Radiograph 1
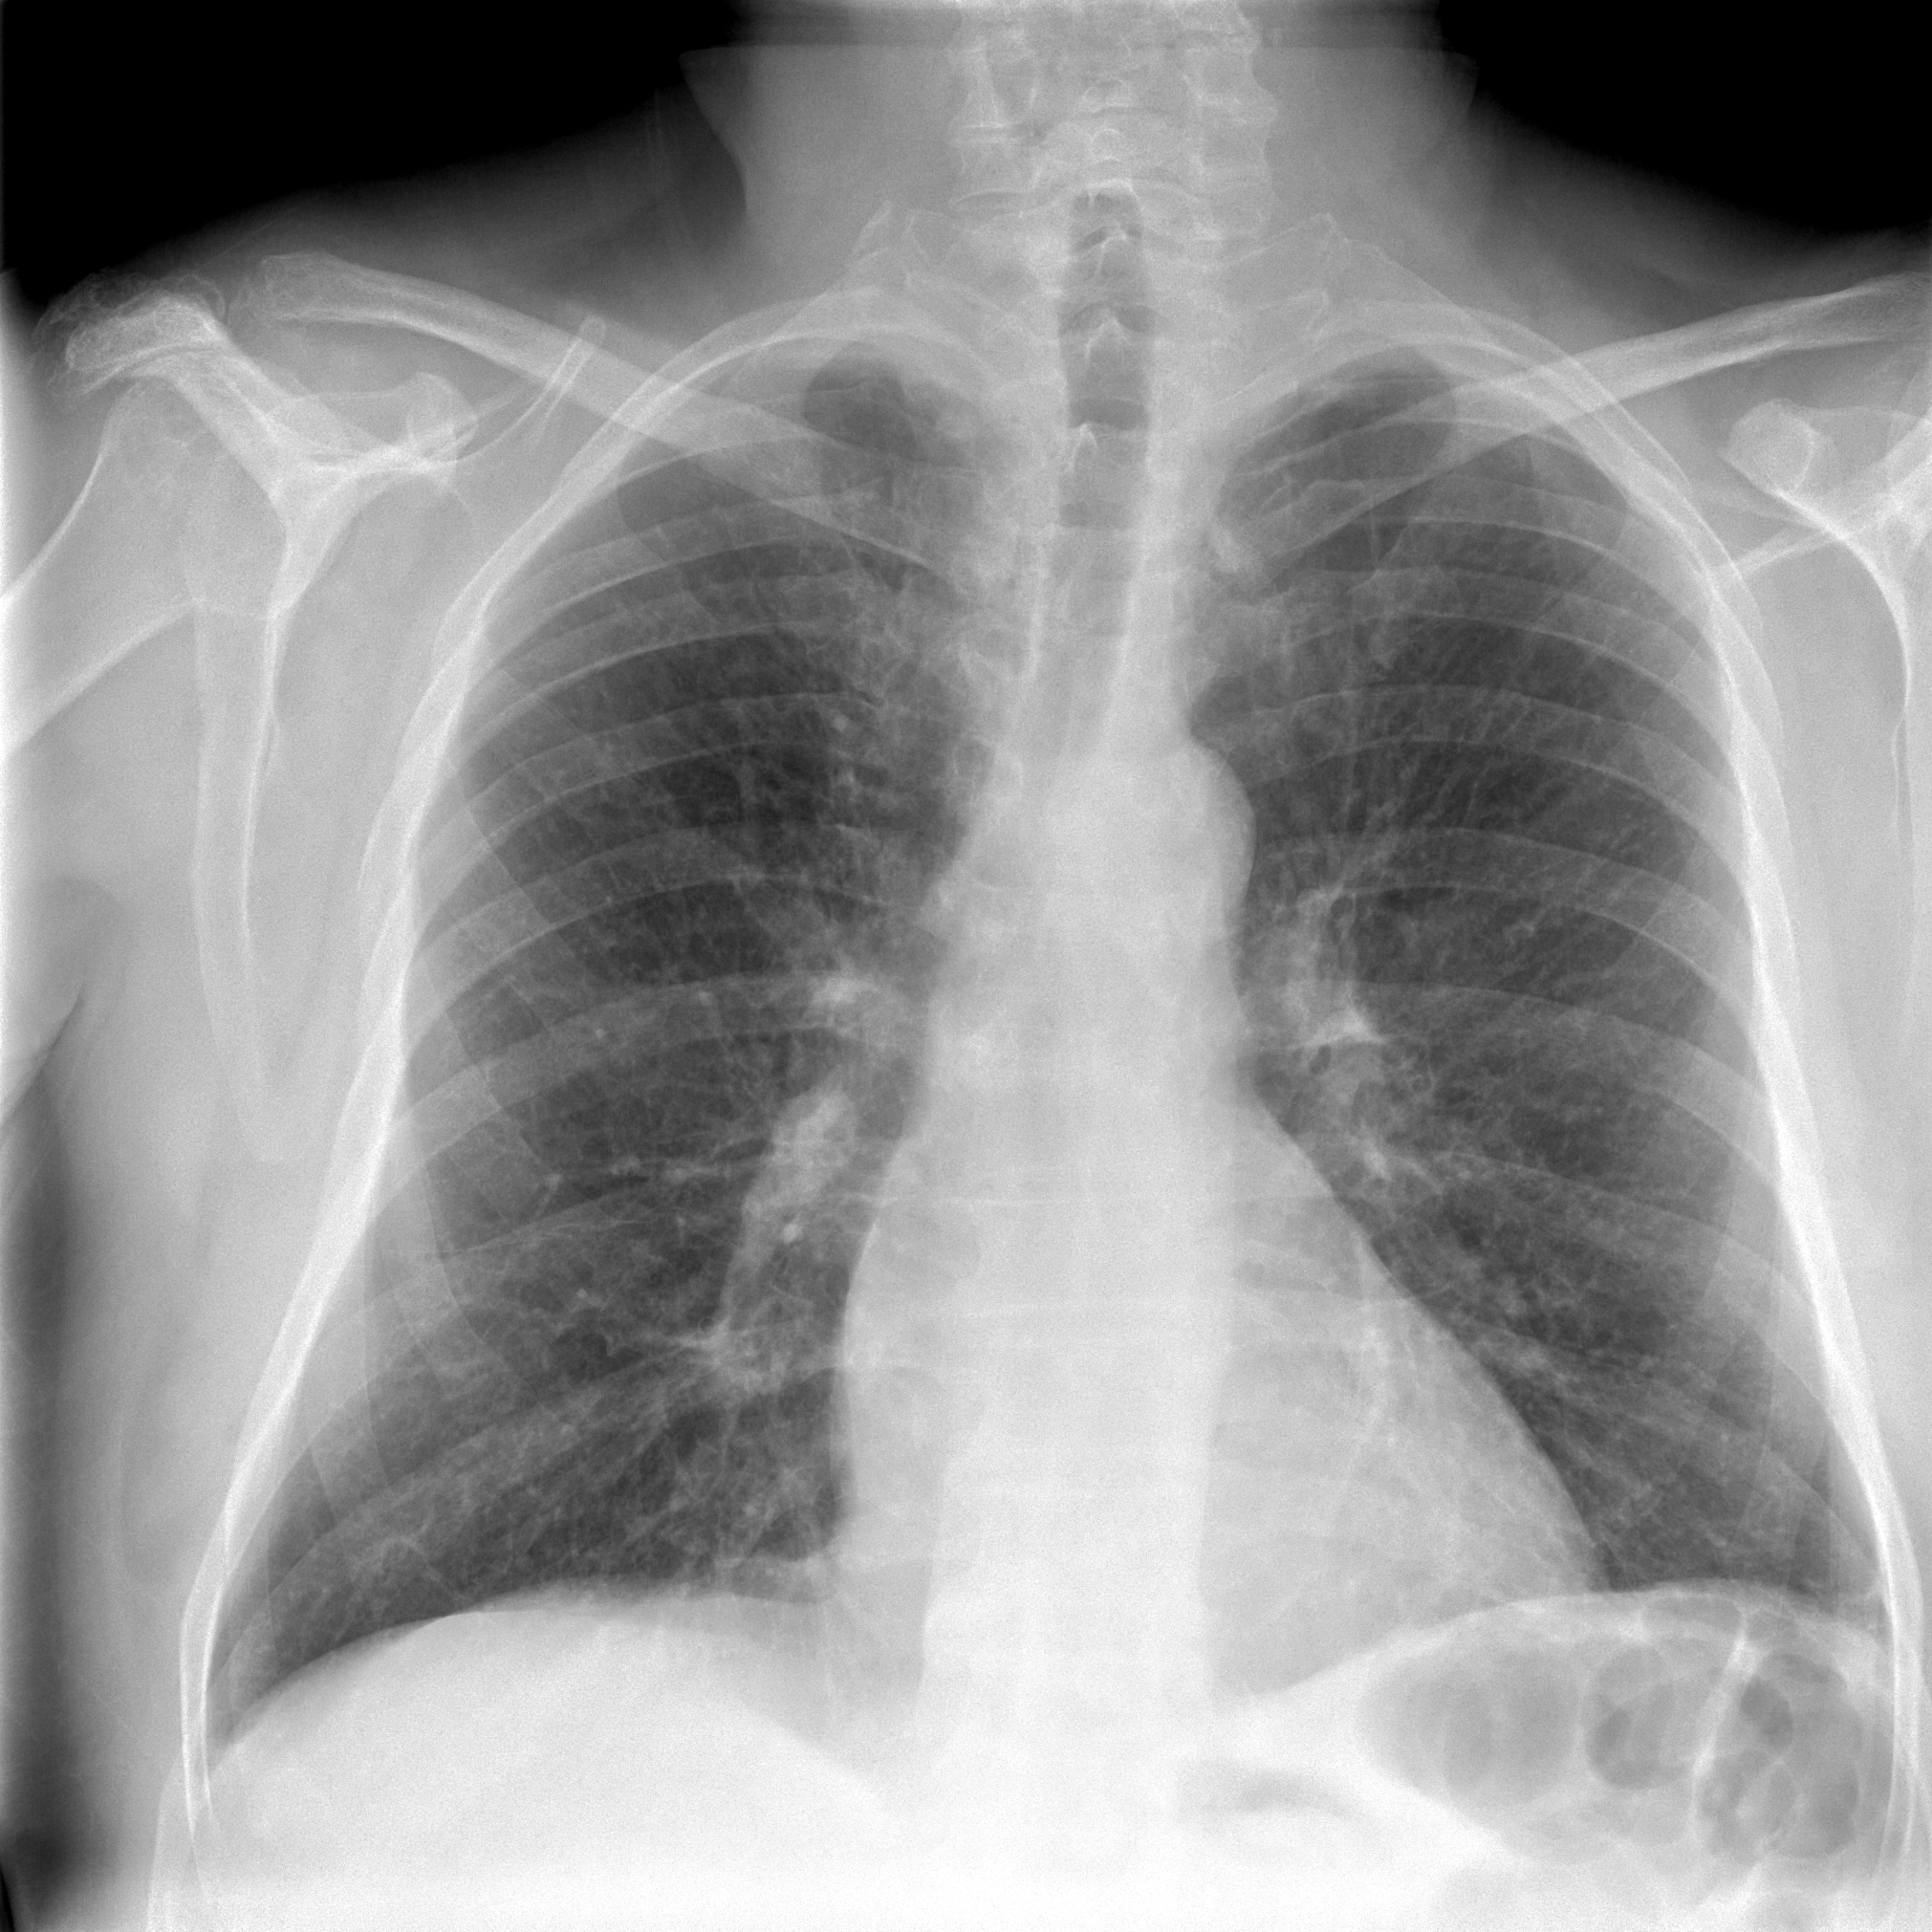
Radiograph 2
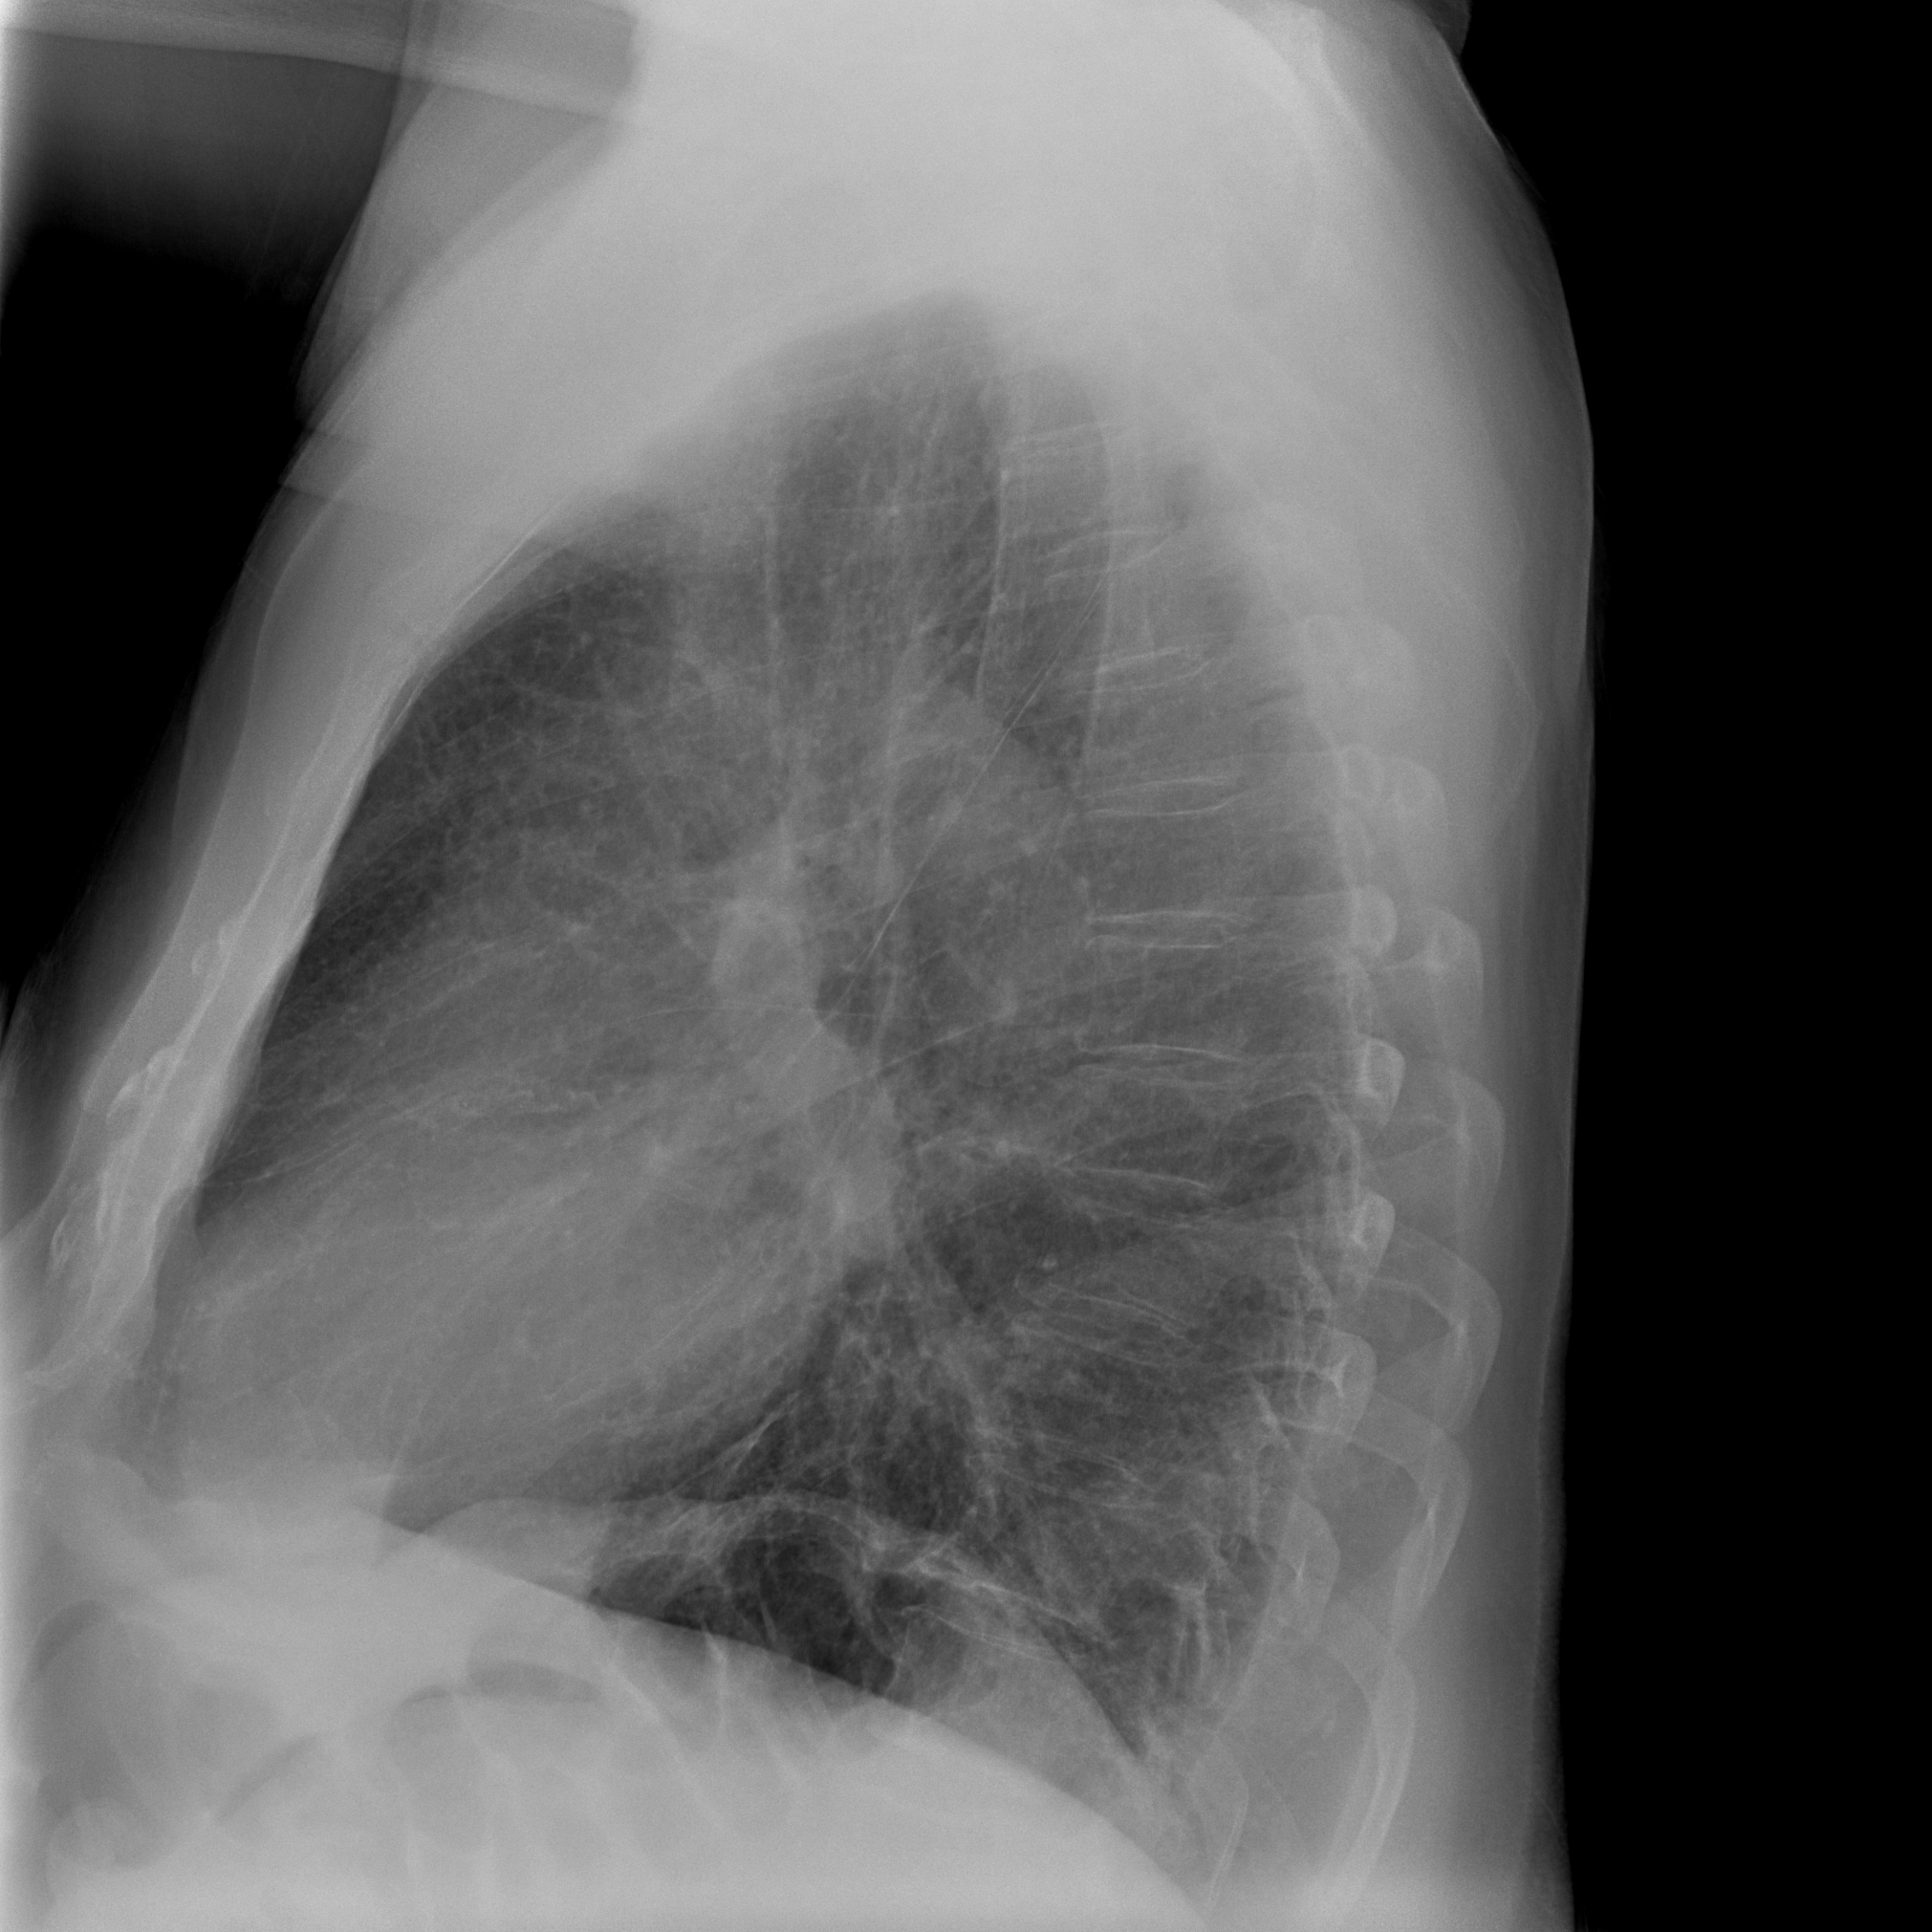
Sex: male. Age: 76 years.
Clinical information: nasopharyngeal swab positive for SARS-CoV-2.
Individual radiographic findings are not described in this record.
Chest radiographs from one examination: PA (Radiograph 1), lateral (Radiograph 2).
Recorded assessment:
No apparent lung abnormality.